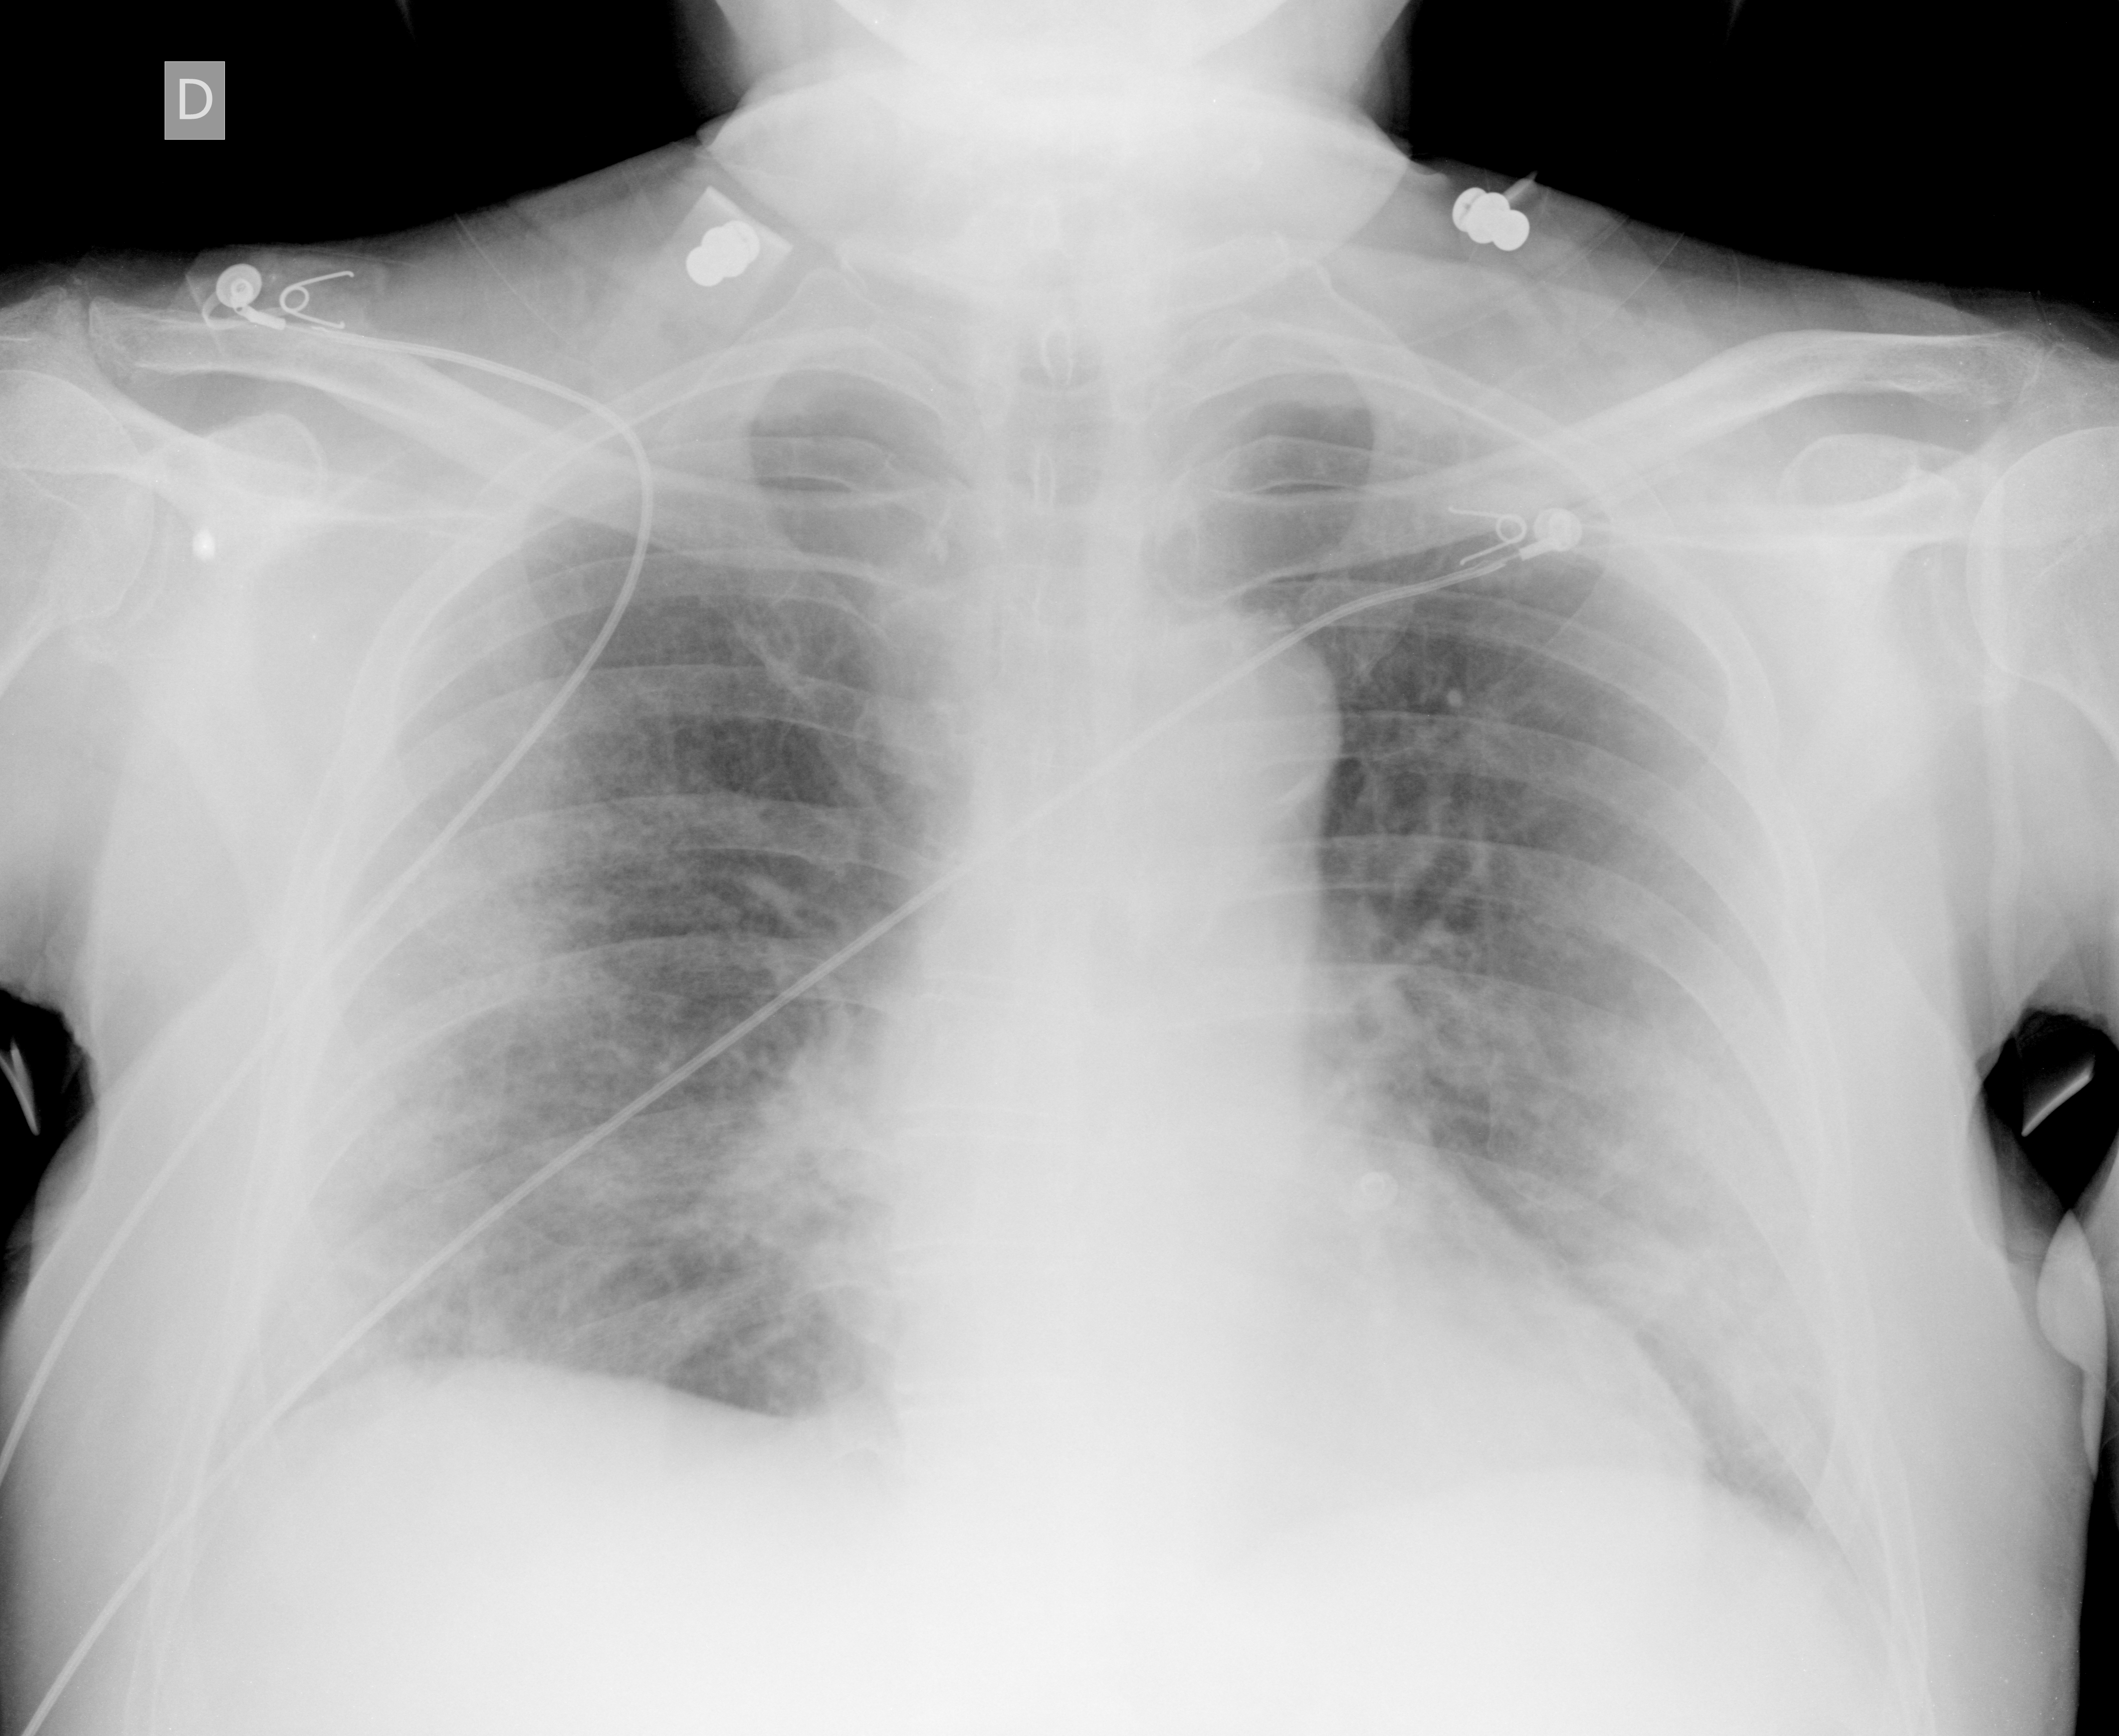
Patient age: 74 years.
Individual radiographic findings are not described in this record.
{
  "study": "chest radiograph",
  "view": "AP (anteroposterior)",
  "patient_sex": "male",
  "sars_cov_2_swab": "positive (virus detected)"
}